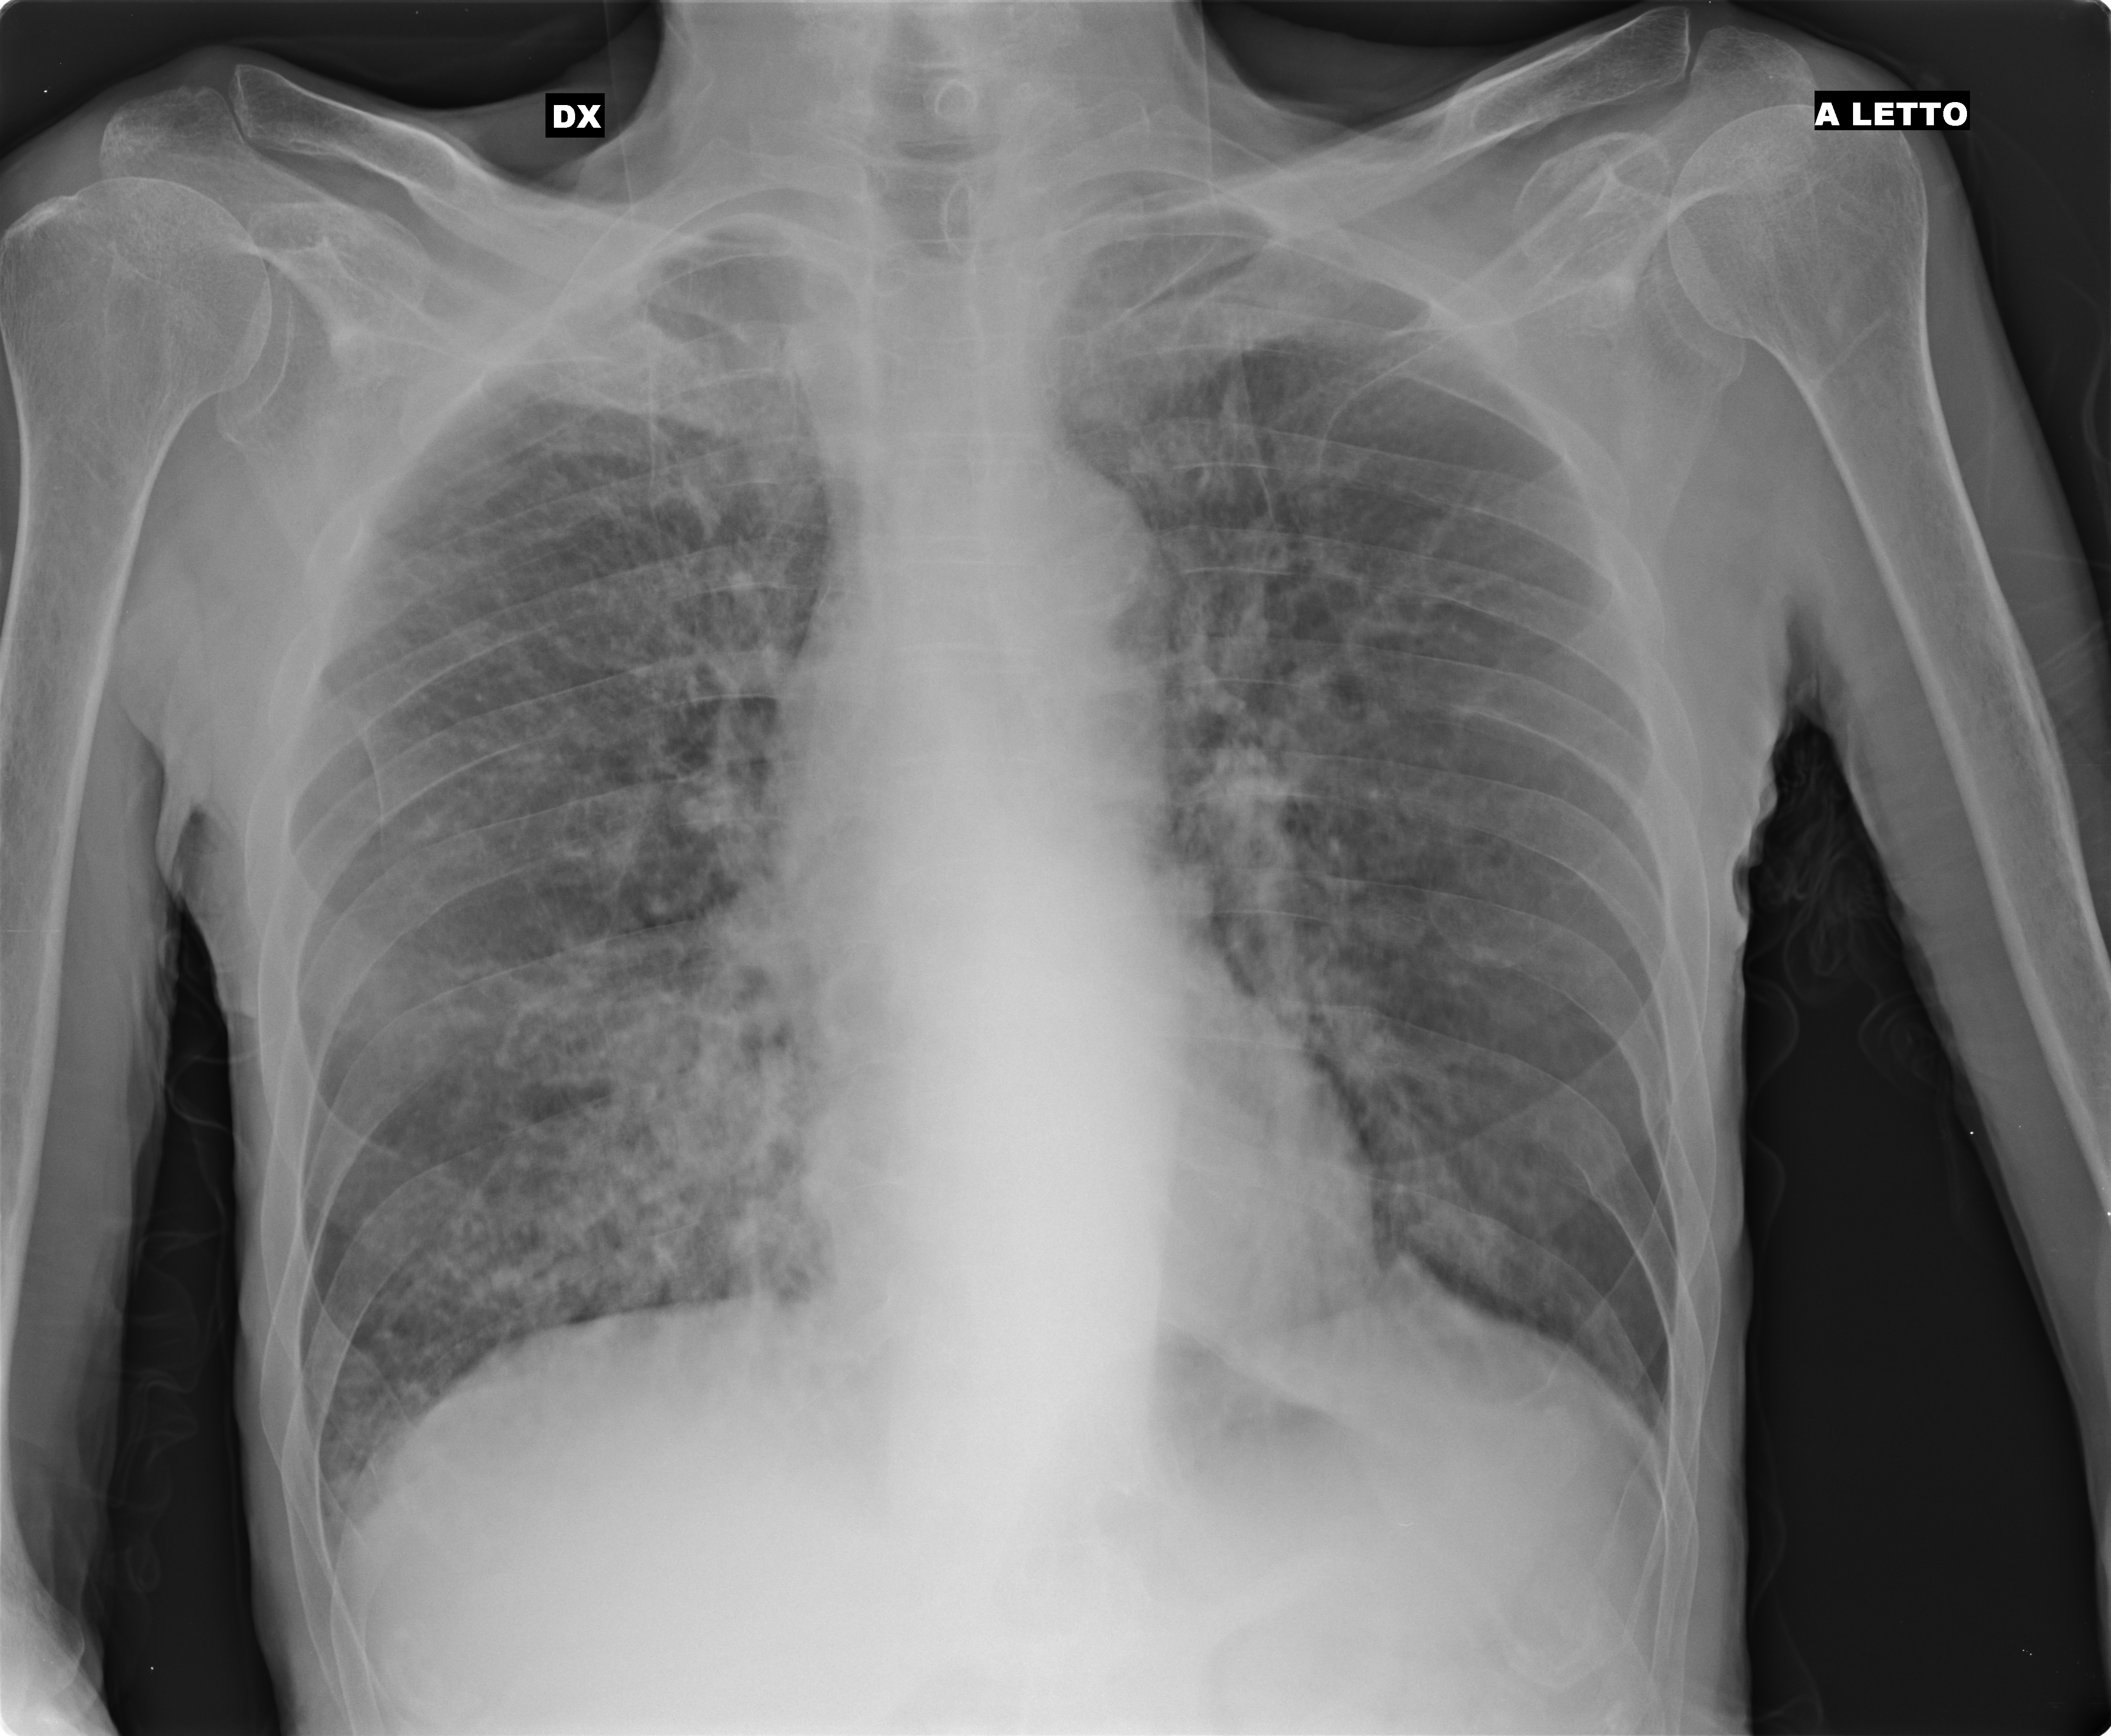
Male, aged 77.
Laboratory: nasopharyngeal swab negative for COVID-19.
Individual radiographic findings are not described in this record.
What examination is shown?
Chest X-ray (CXR).
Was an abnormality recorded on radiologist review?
Yes. Radiologists classed the examination as showing a radiological finding.